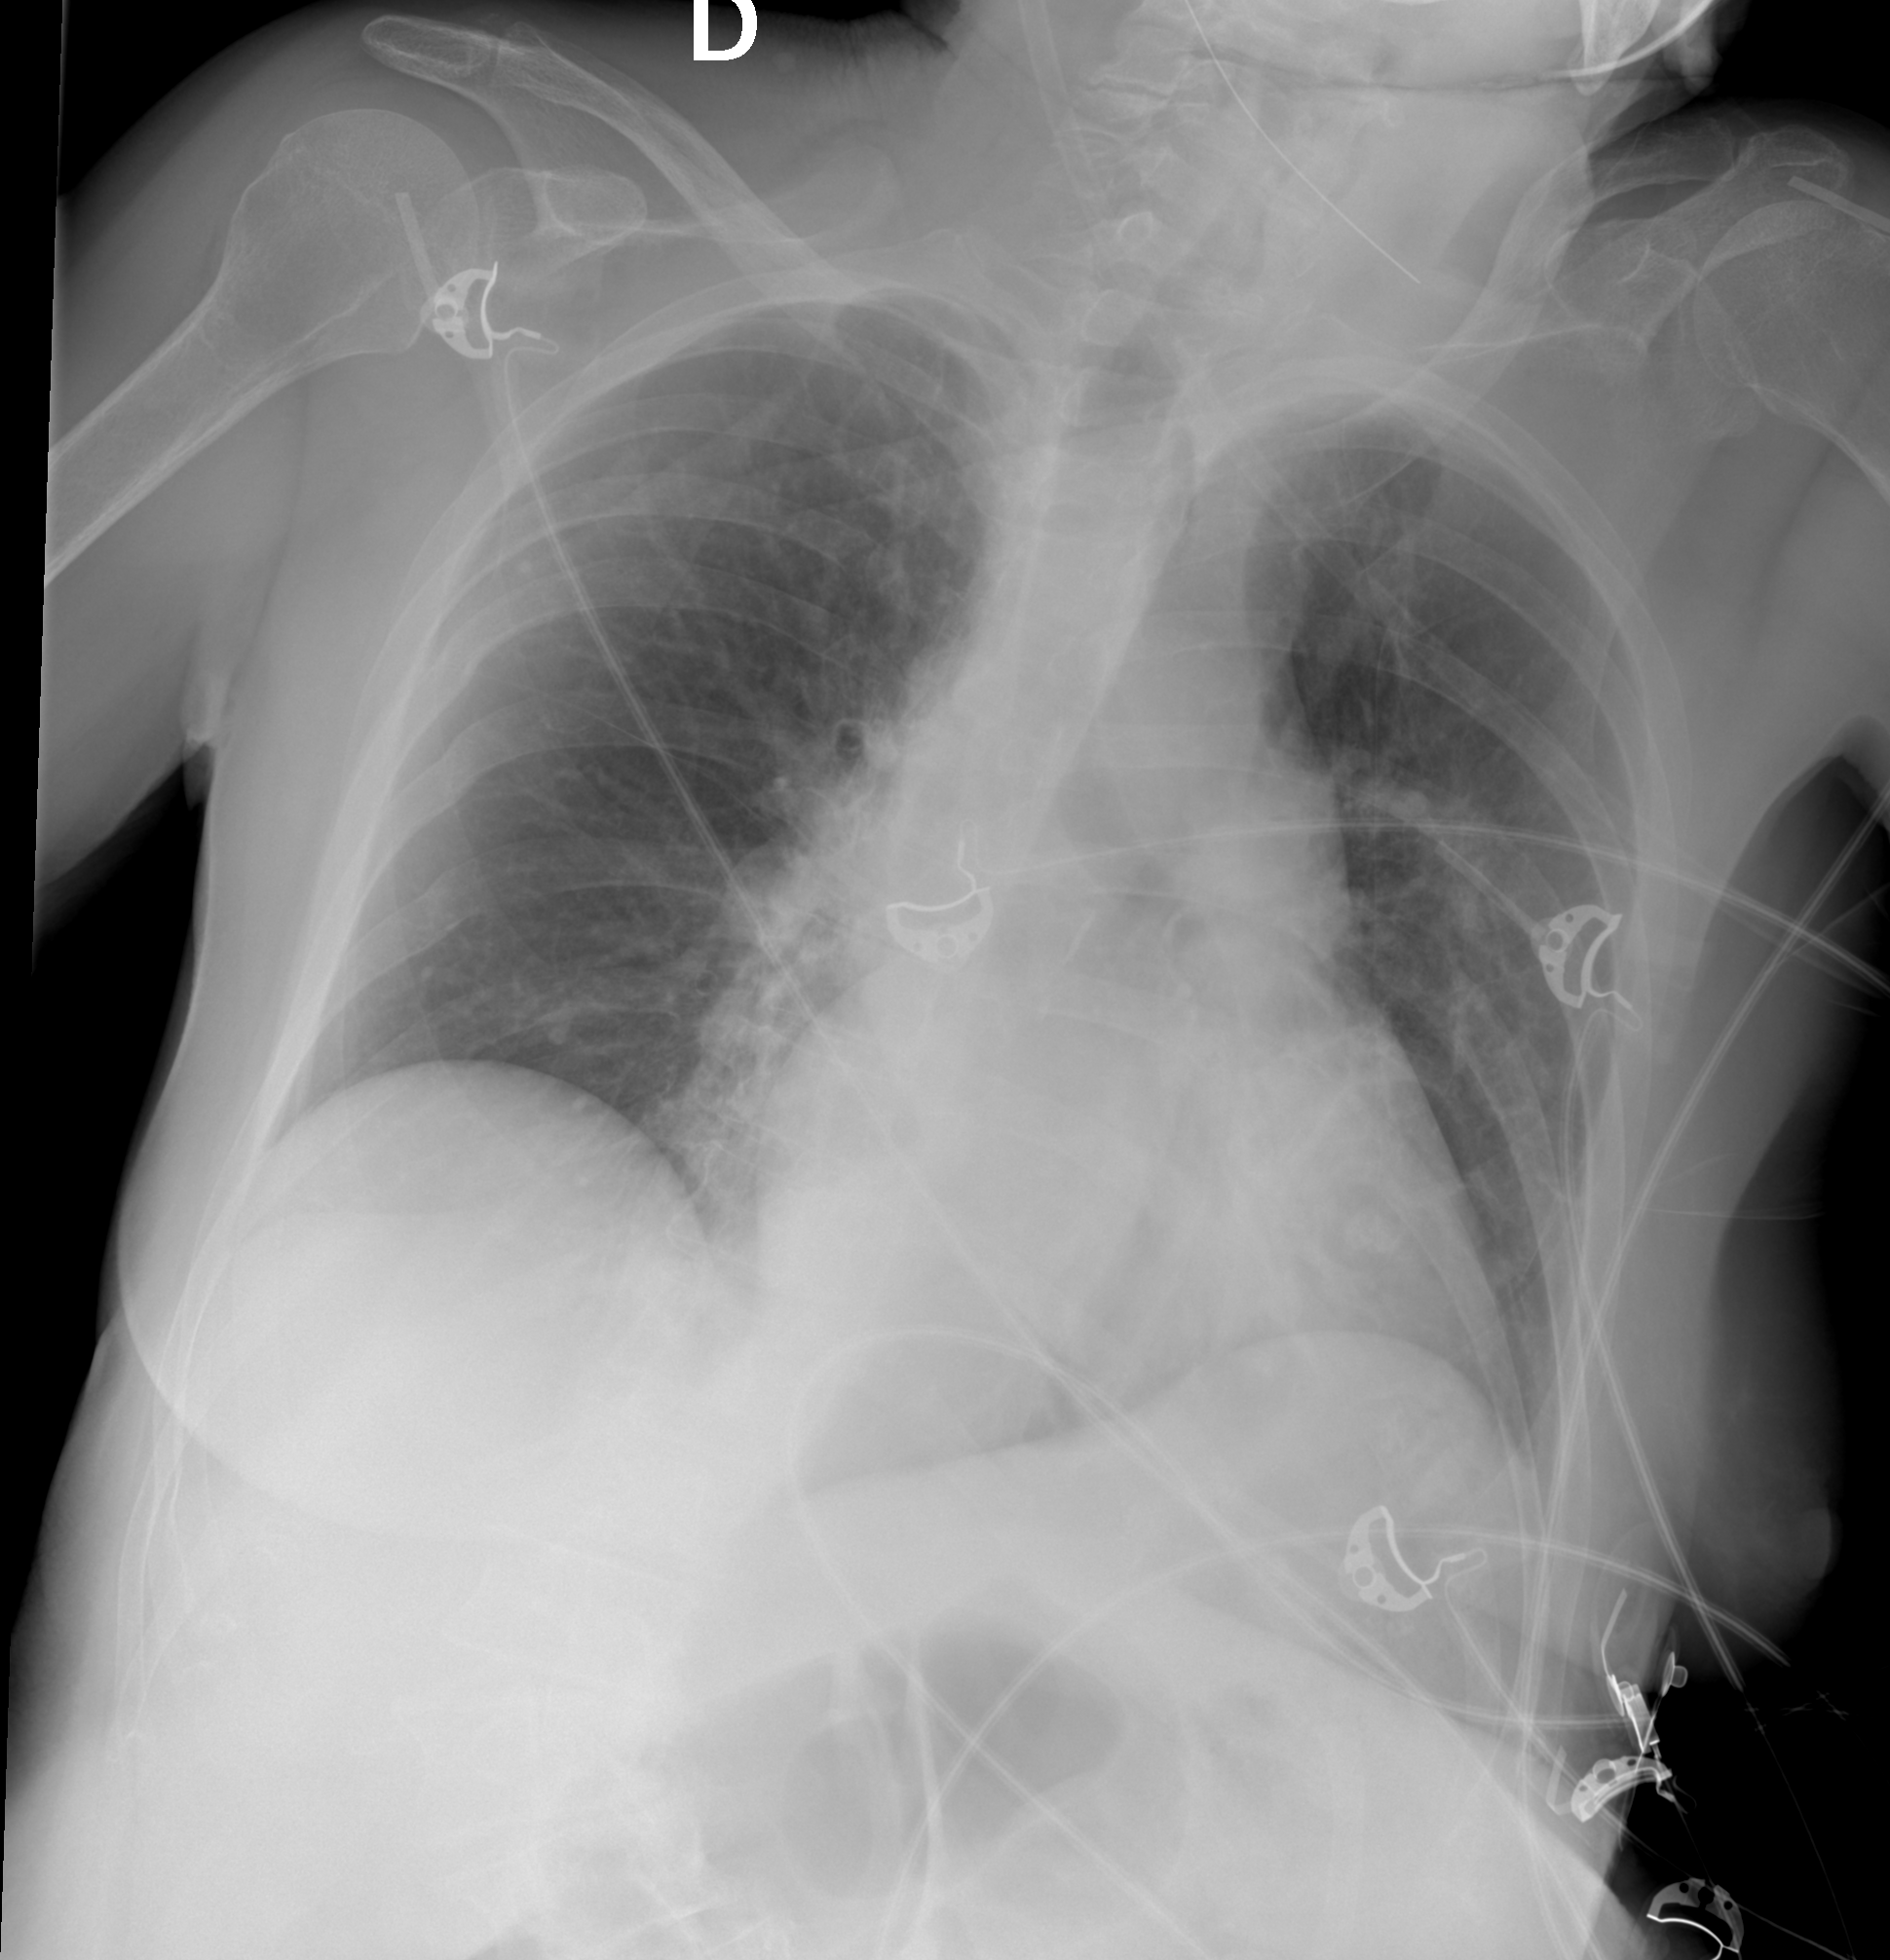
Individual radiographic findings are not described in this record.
Study: chest X-ray
View: AP
SARS-CoV-2 swab result: positive